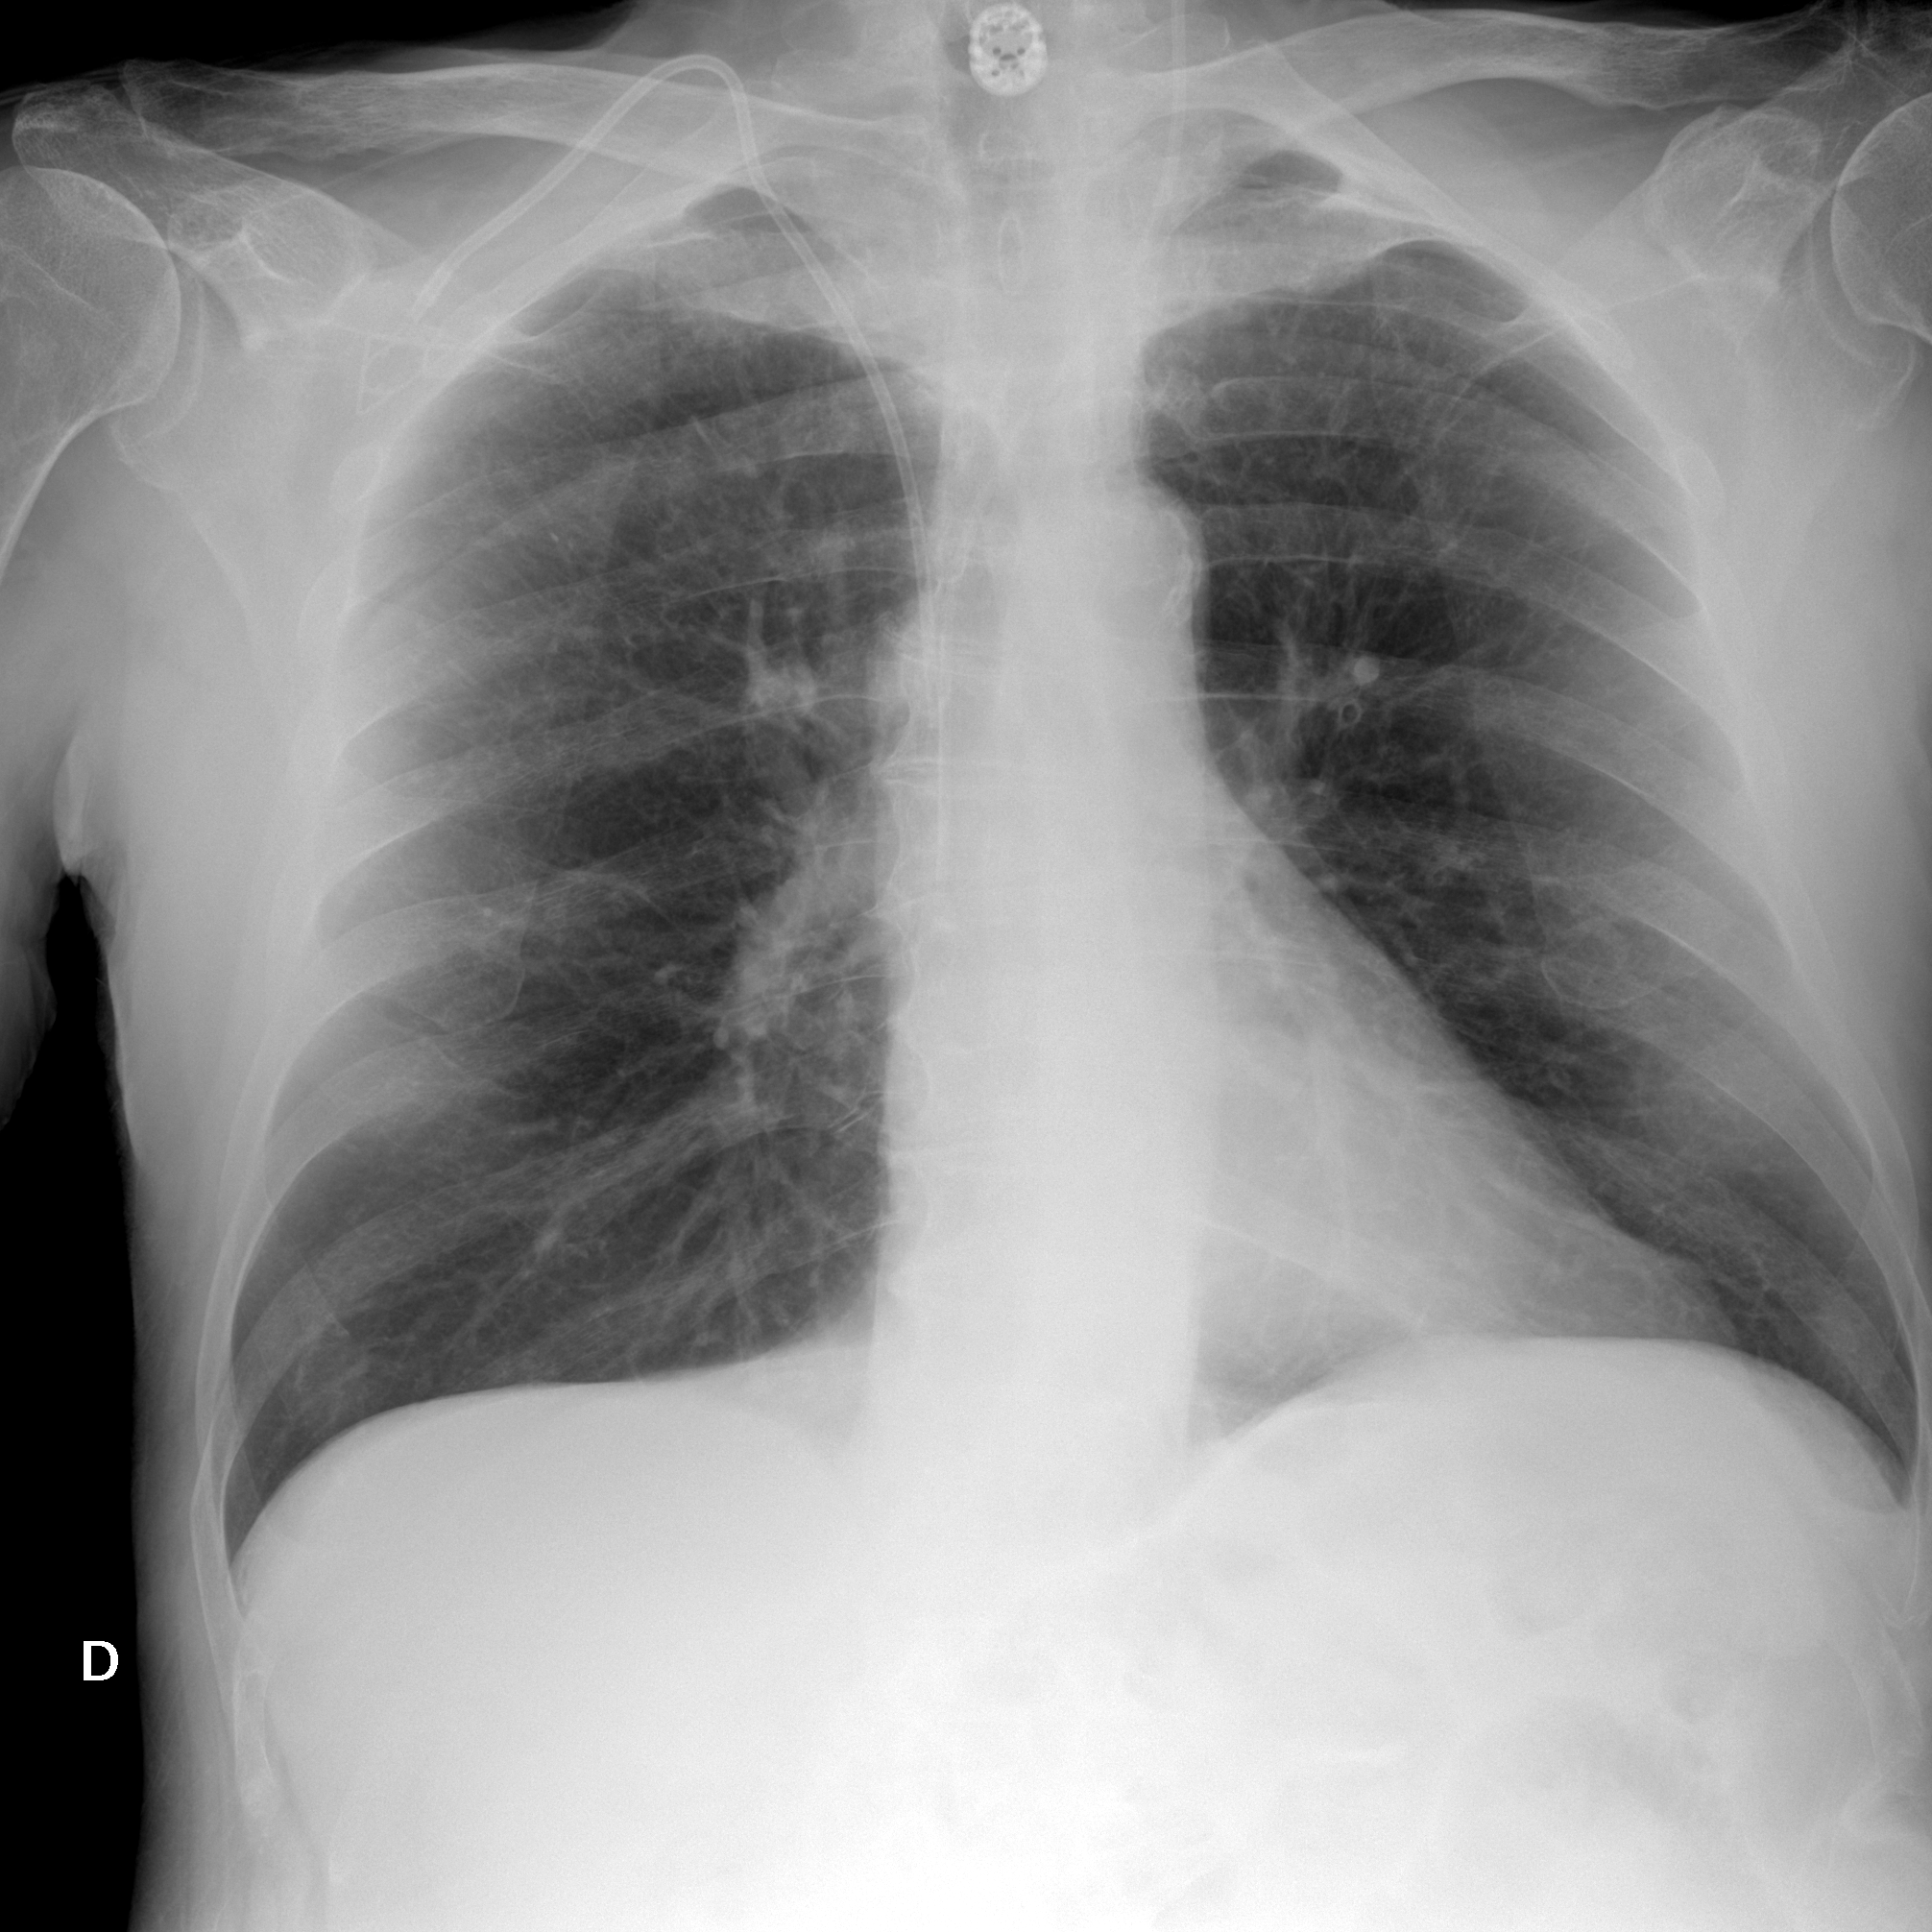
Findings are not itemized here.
Chest radiograph.
Laboratory testing of a nasopharyngeal swab was negative for SARS-CoV-2.
The examination was classed as showing a radiological finding.